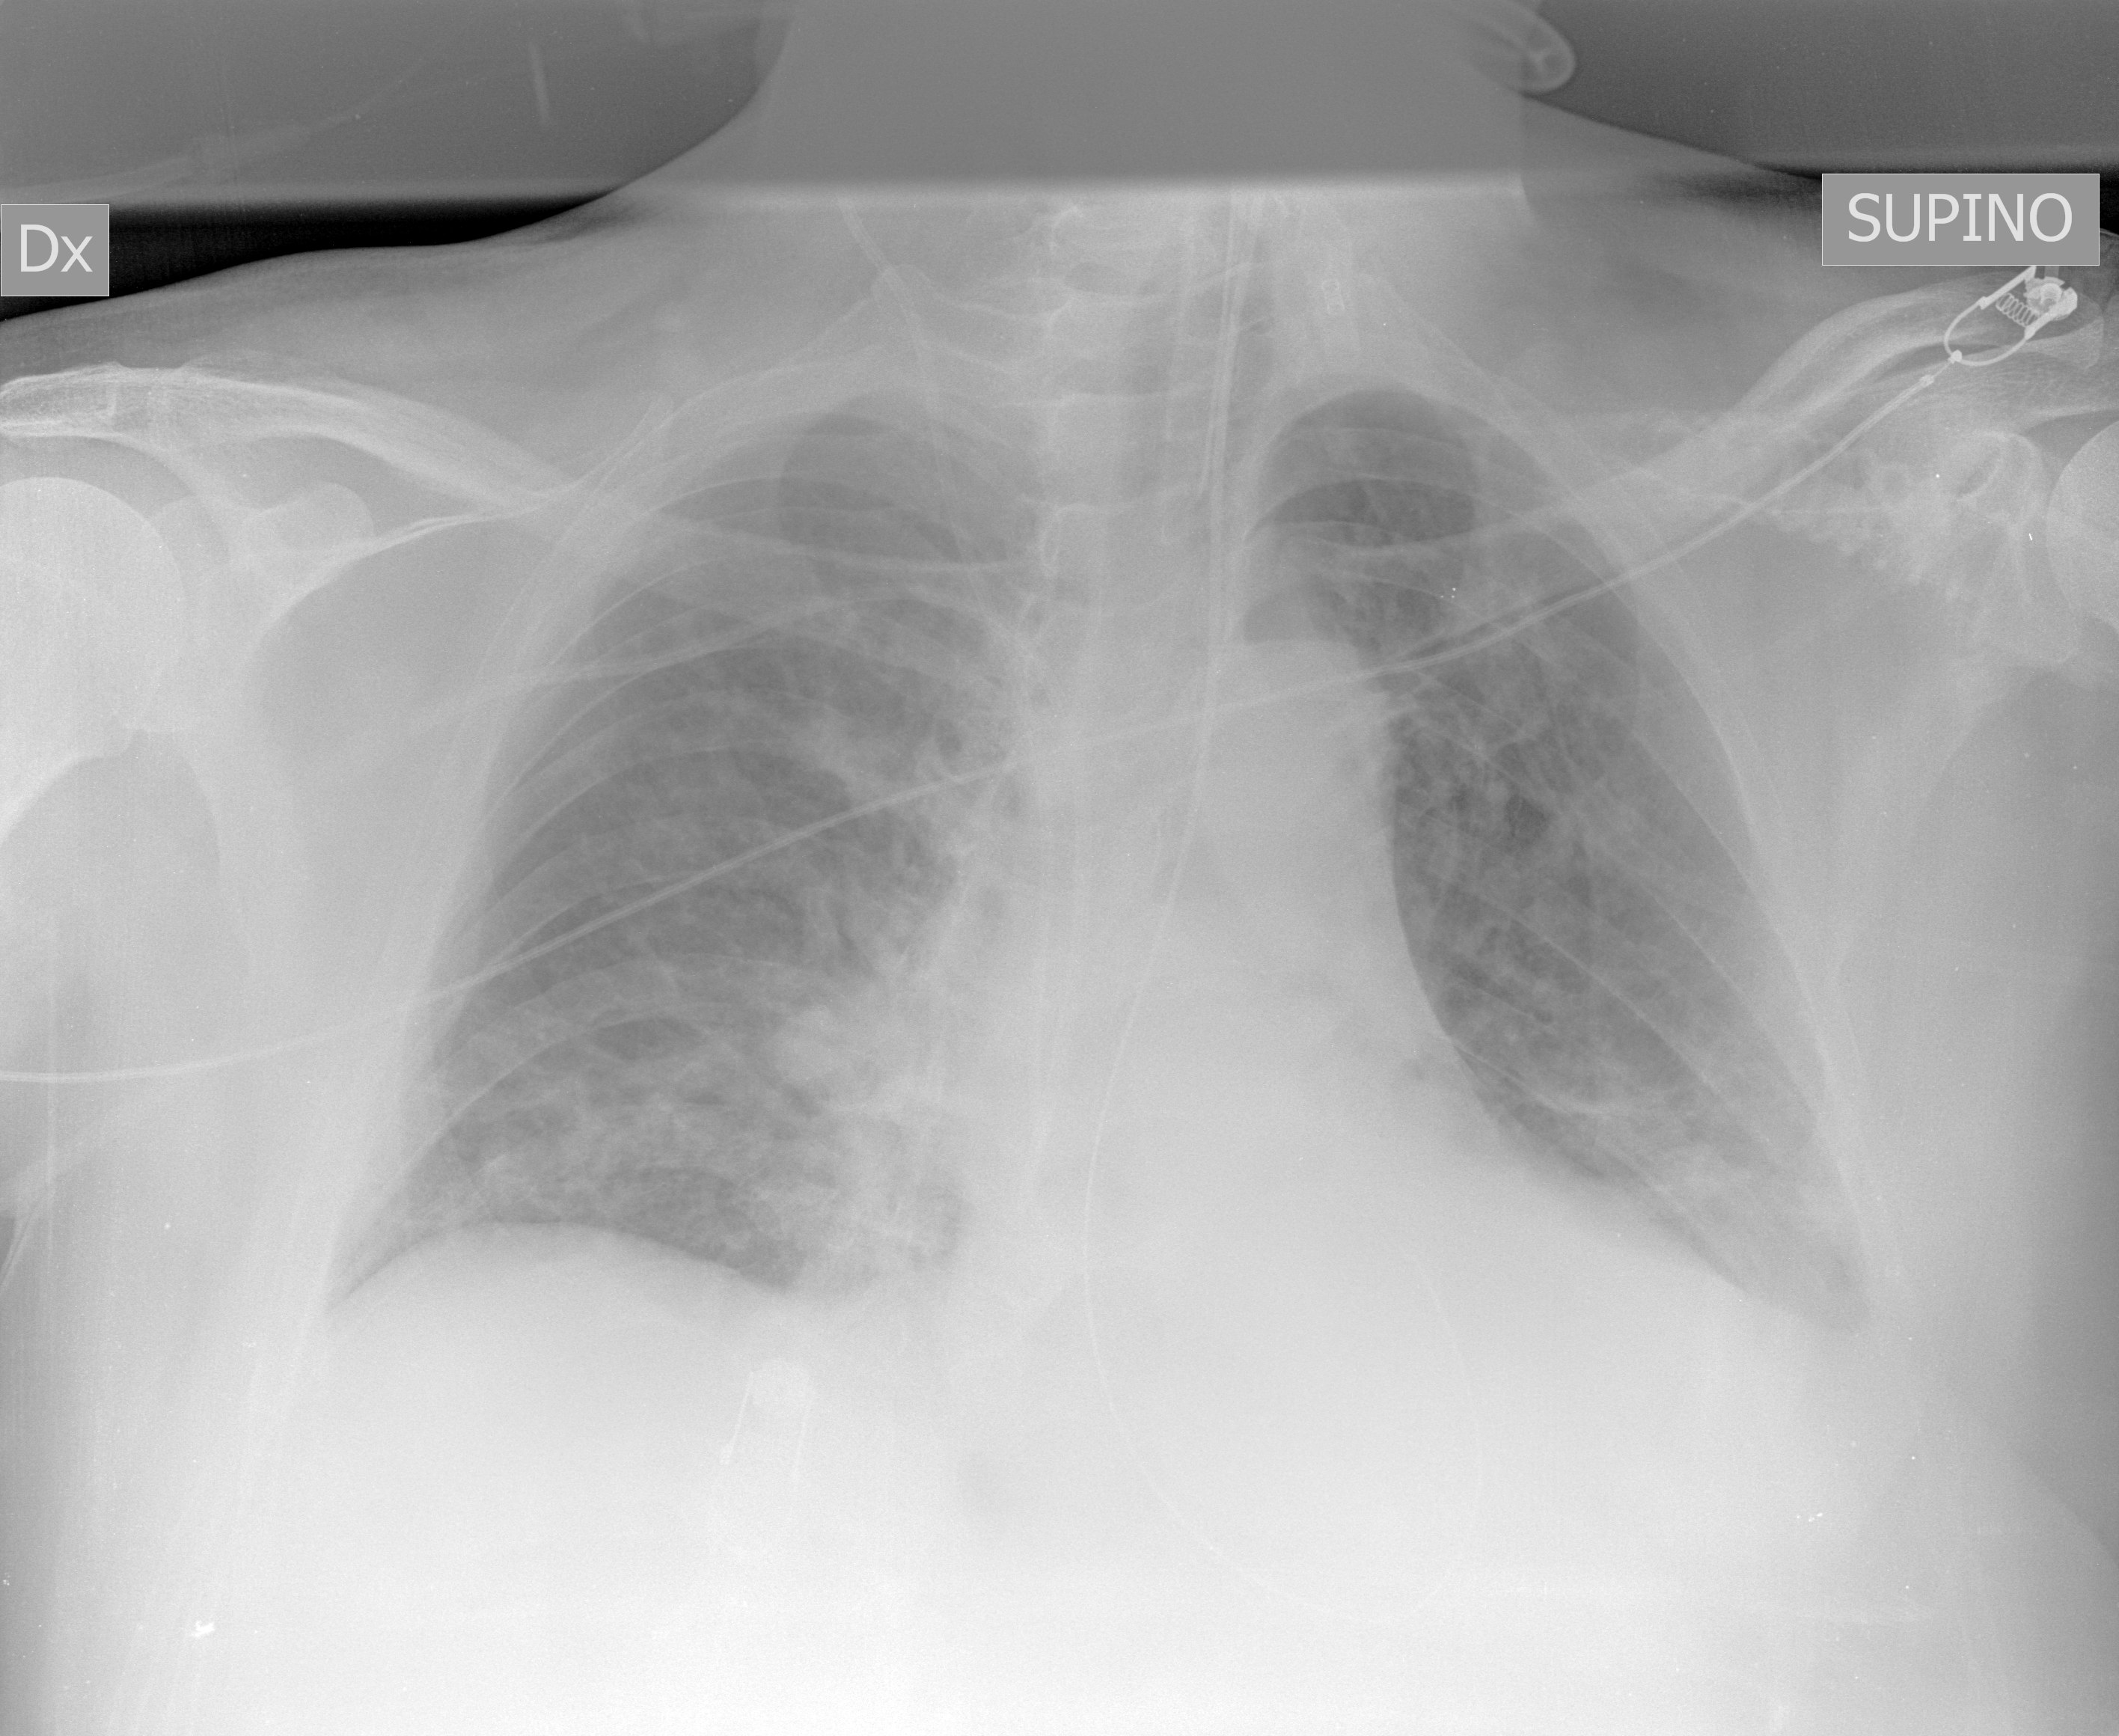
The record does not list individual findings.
This is a chest radiograph in the anteroposterior (AP) projection.
A nasopharyngeal swab confirmed SARS-CoV-2 infection in this patient.